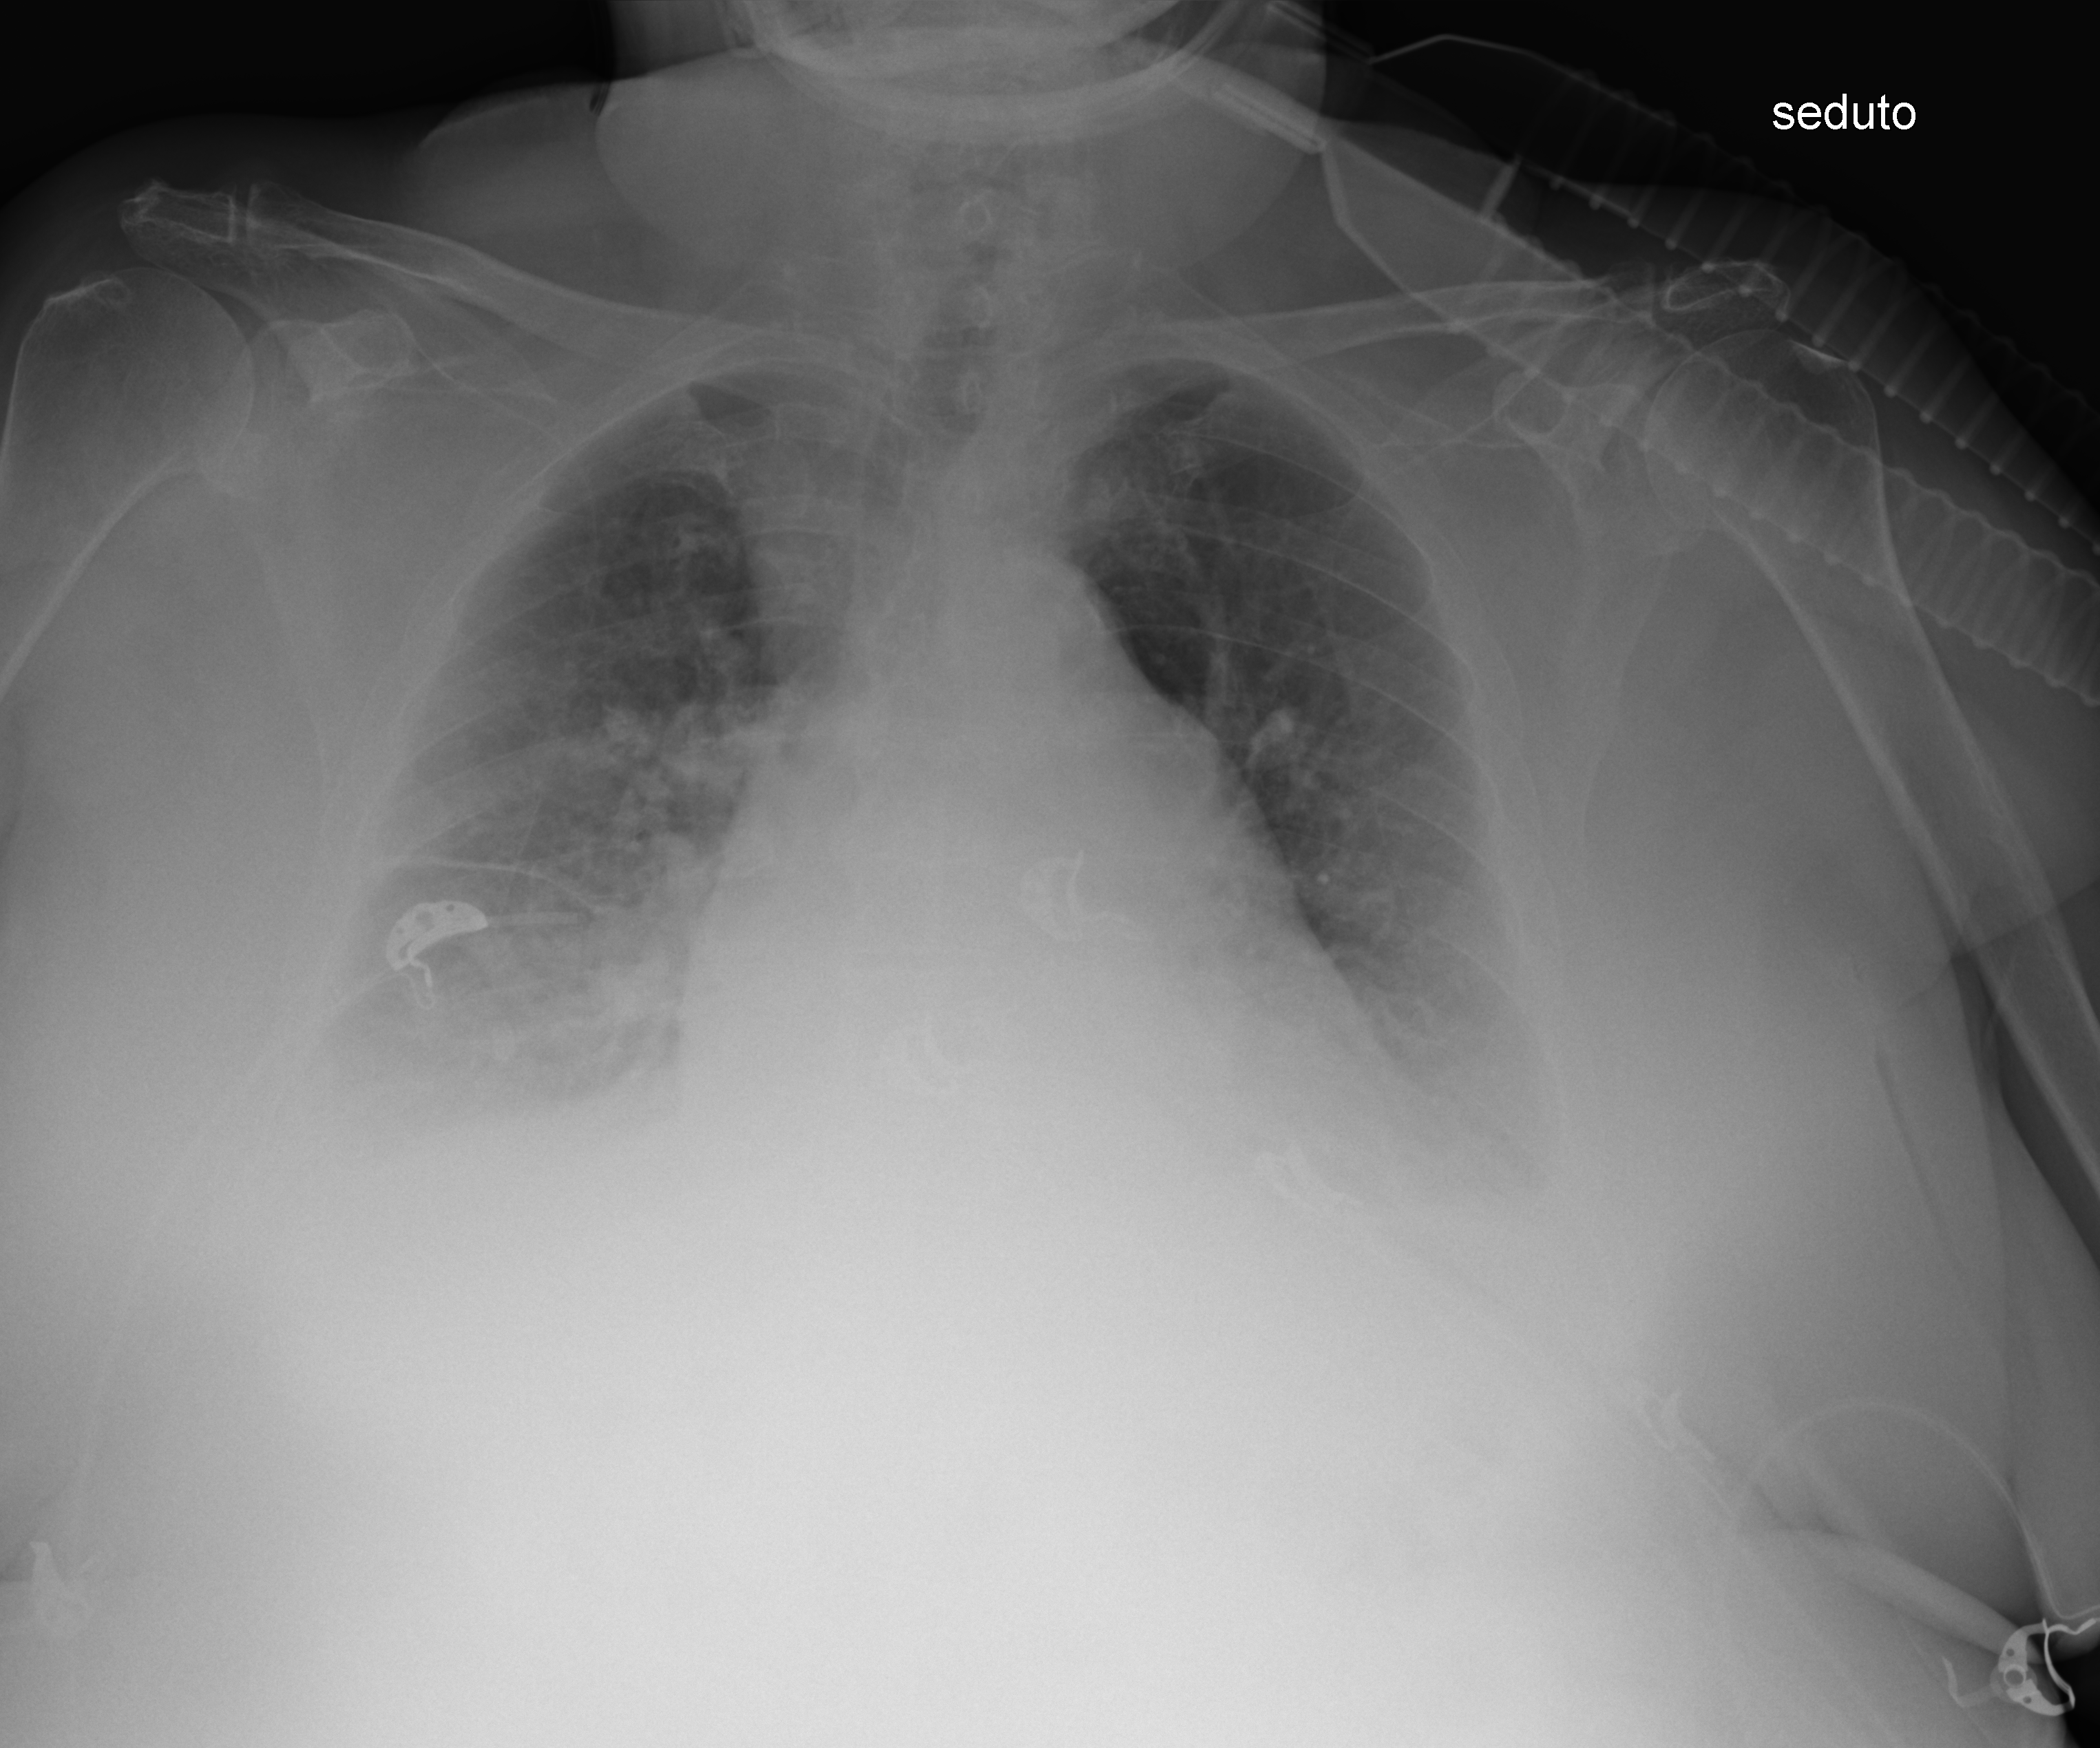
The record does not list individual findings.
Chest radiograph, AP (anteroposterior) view.
Laboratory testing of a nasopharyngeal swab was negative for SARS-CoV-2.
A radiological abnormality was recorded.